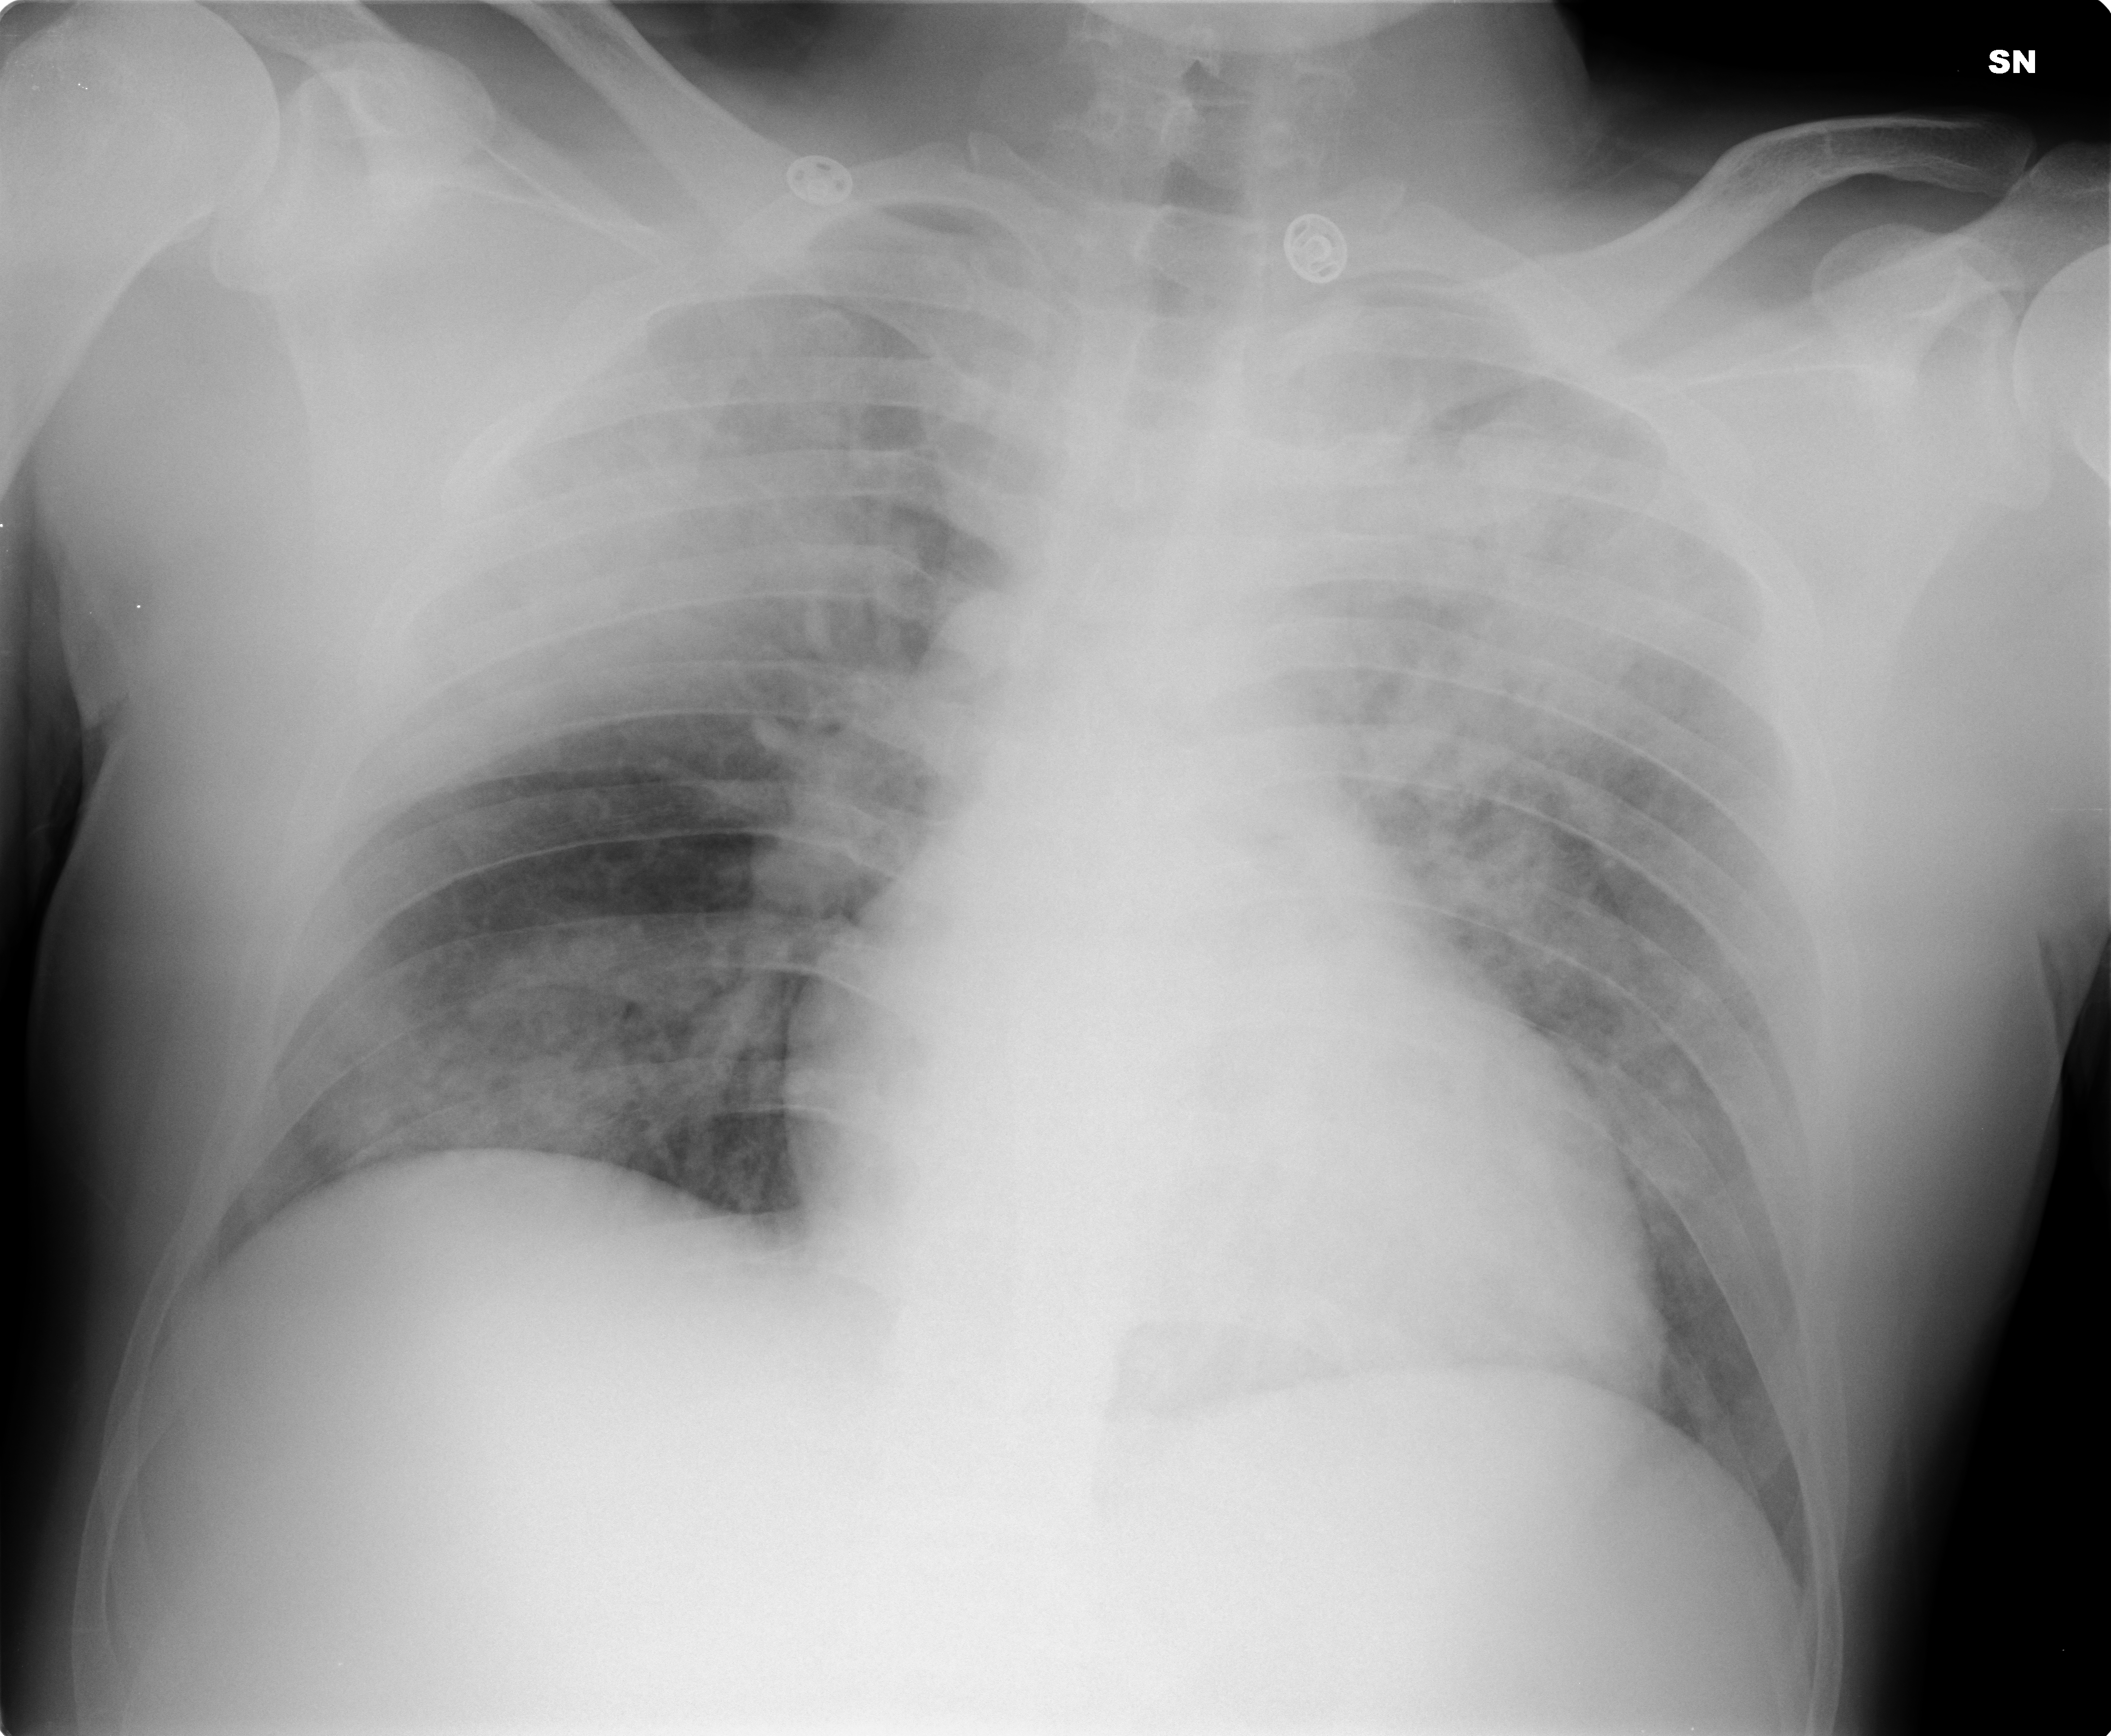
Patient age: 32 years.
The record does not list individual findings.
Study: CXR
Radiologists' label: radiological finding recorded
SARS-CoV-2 swab result: positive